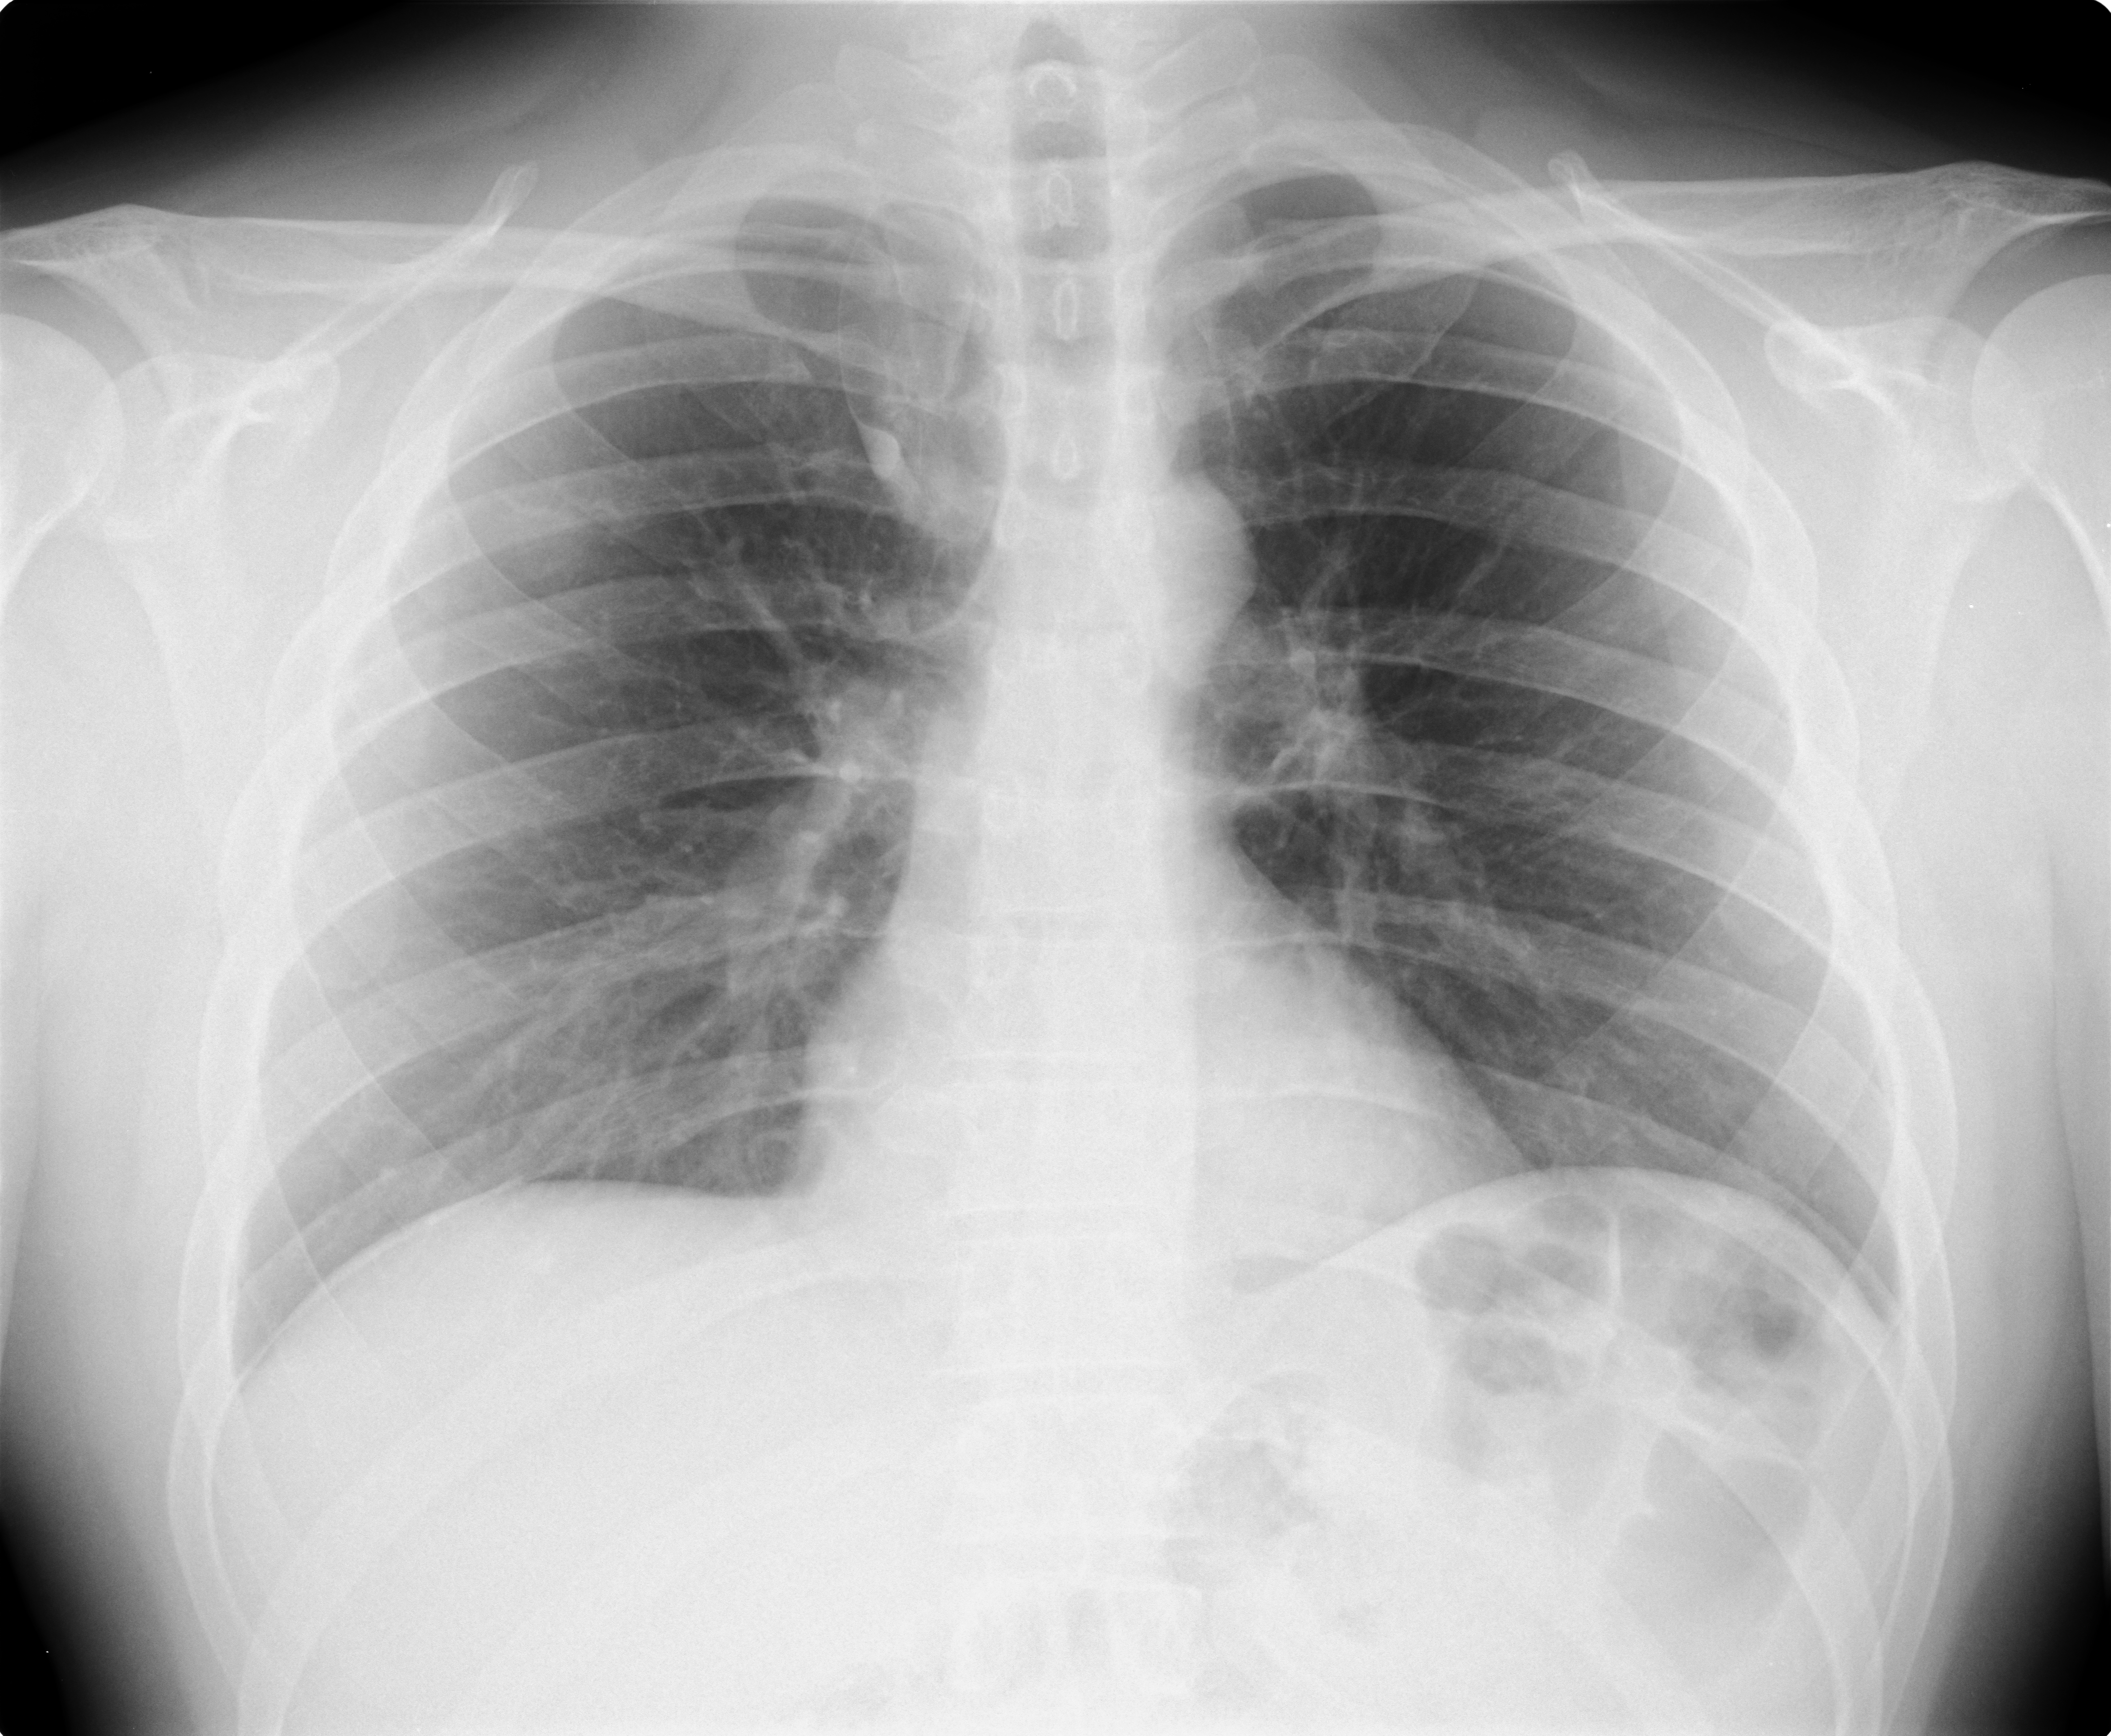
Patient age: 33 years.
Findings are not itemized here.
{
  "exam": "chest radiograph",
  "sex": "male",
  "covid19_swab": "positive",
  "radiologist_review": "no apparent lung pathology"
}